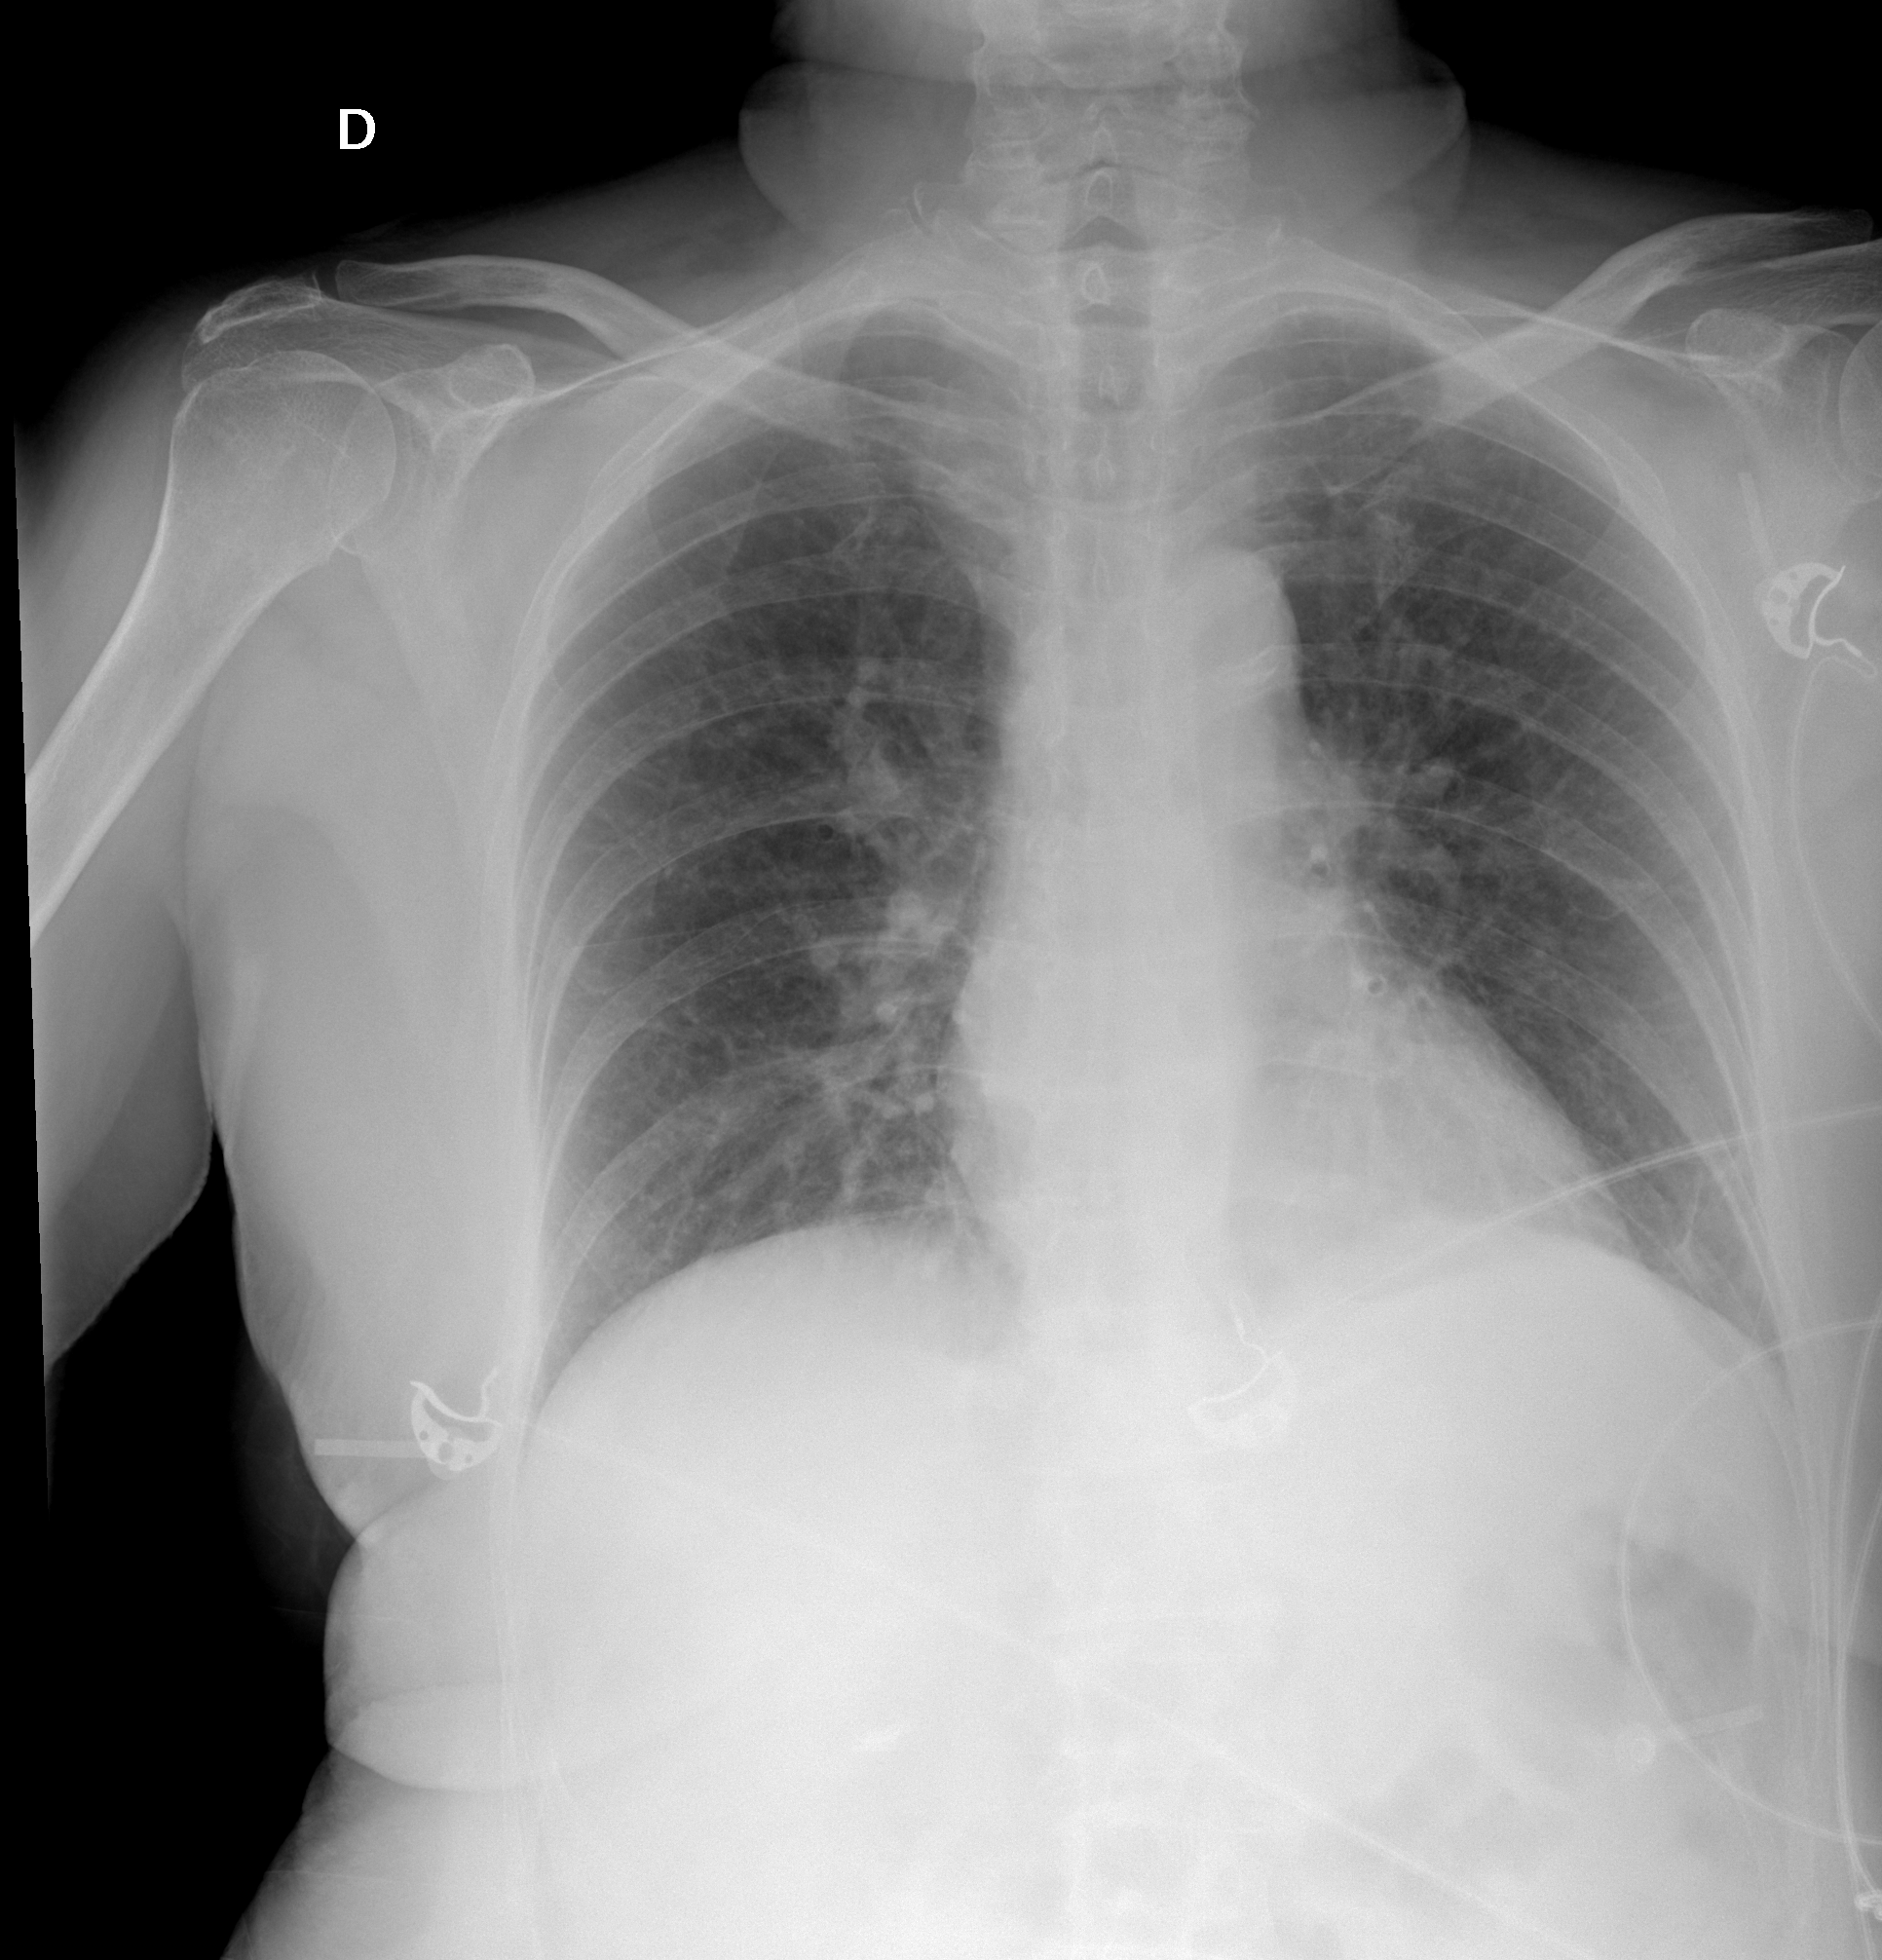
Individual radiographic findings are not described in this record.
Examination: chest radiograph, single AP (anteroposterior) view.
The patient tested negative for COVID-19 on a nasopharyngeal swab.
The examination was labelled as showing no apparent lung abnormality.